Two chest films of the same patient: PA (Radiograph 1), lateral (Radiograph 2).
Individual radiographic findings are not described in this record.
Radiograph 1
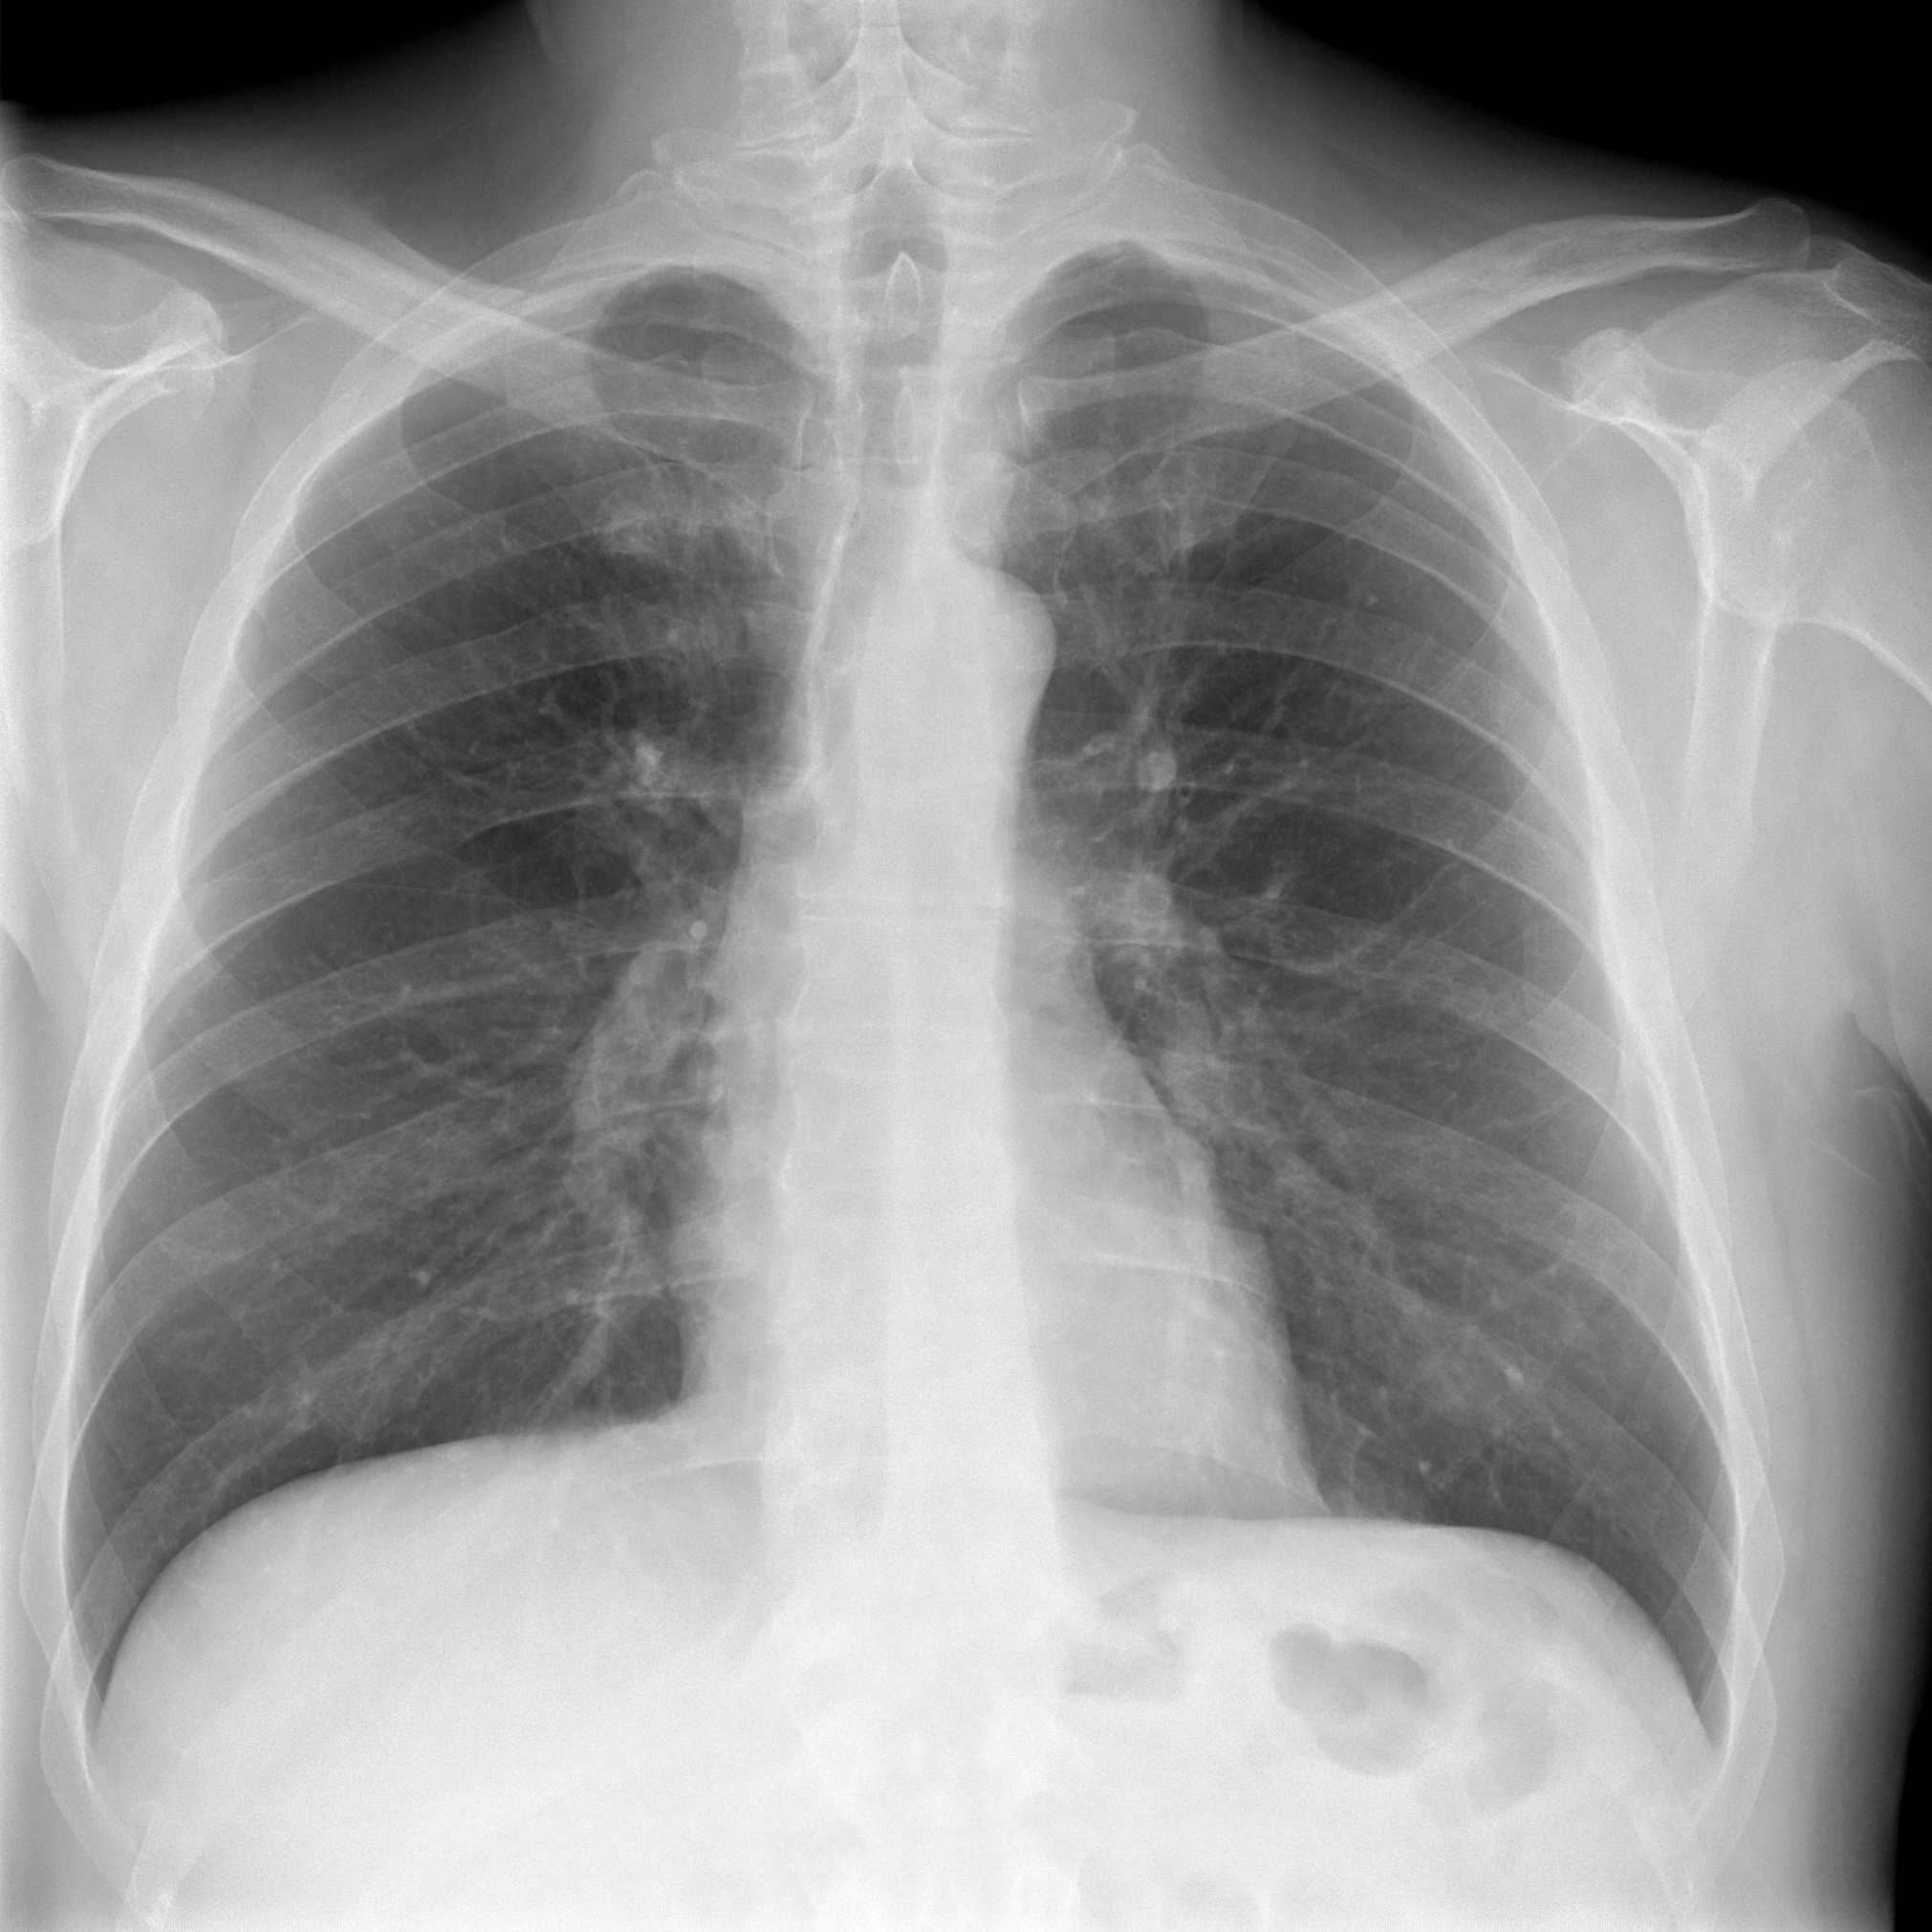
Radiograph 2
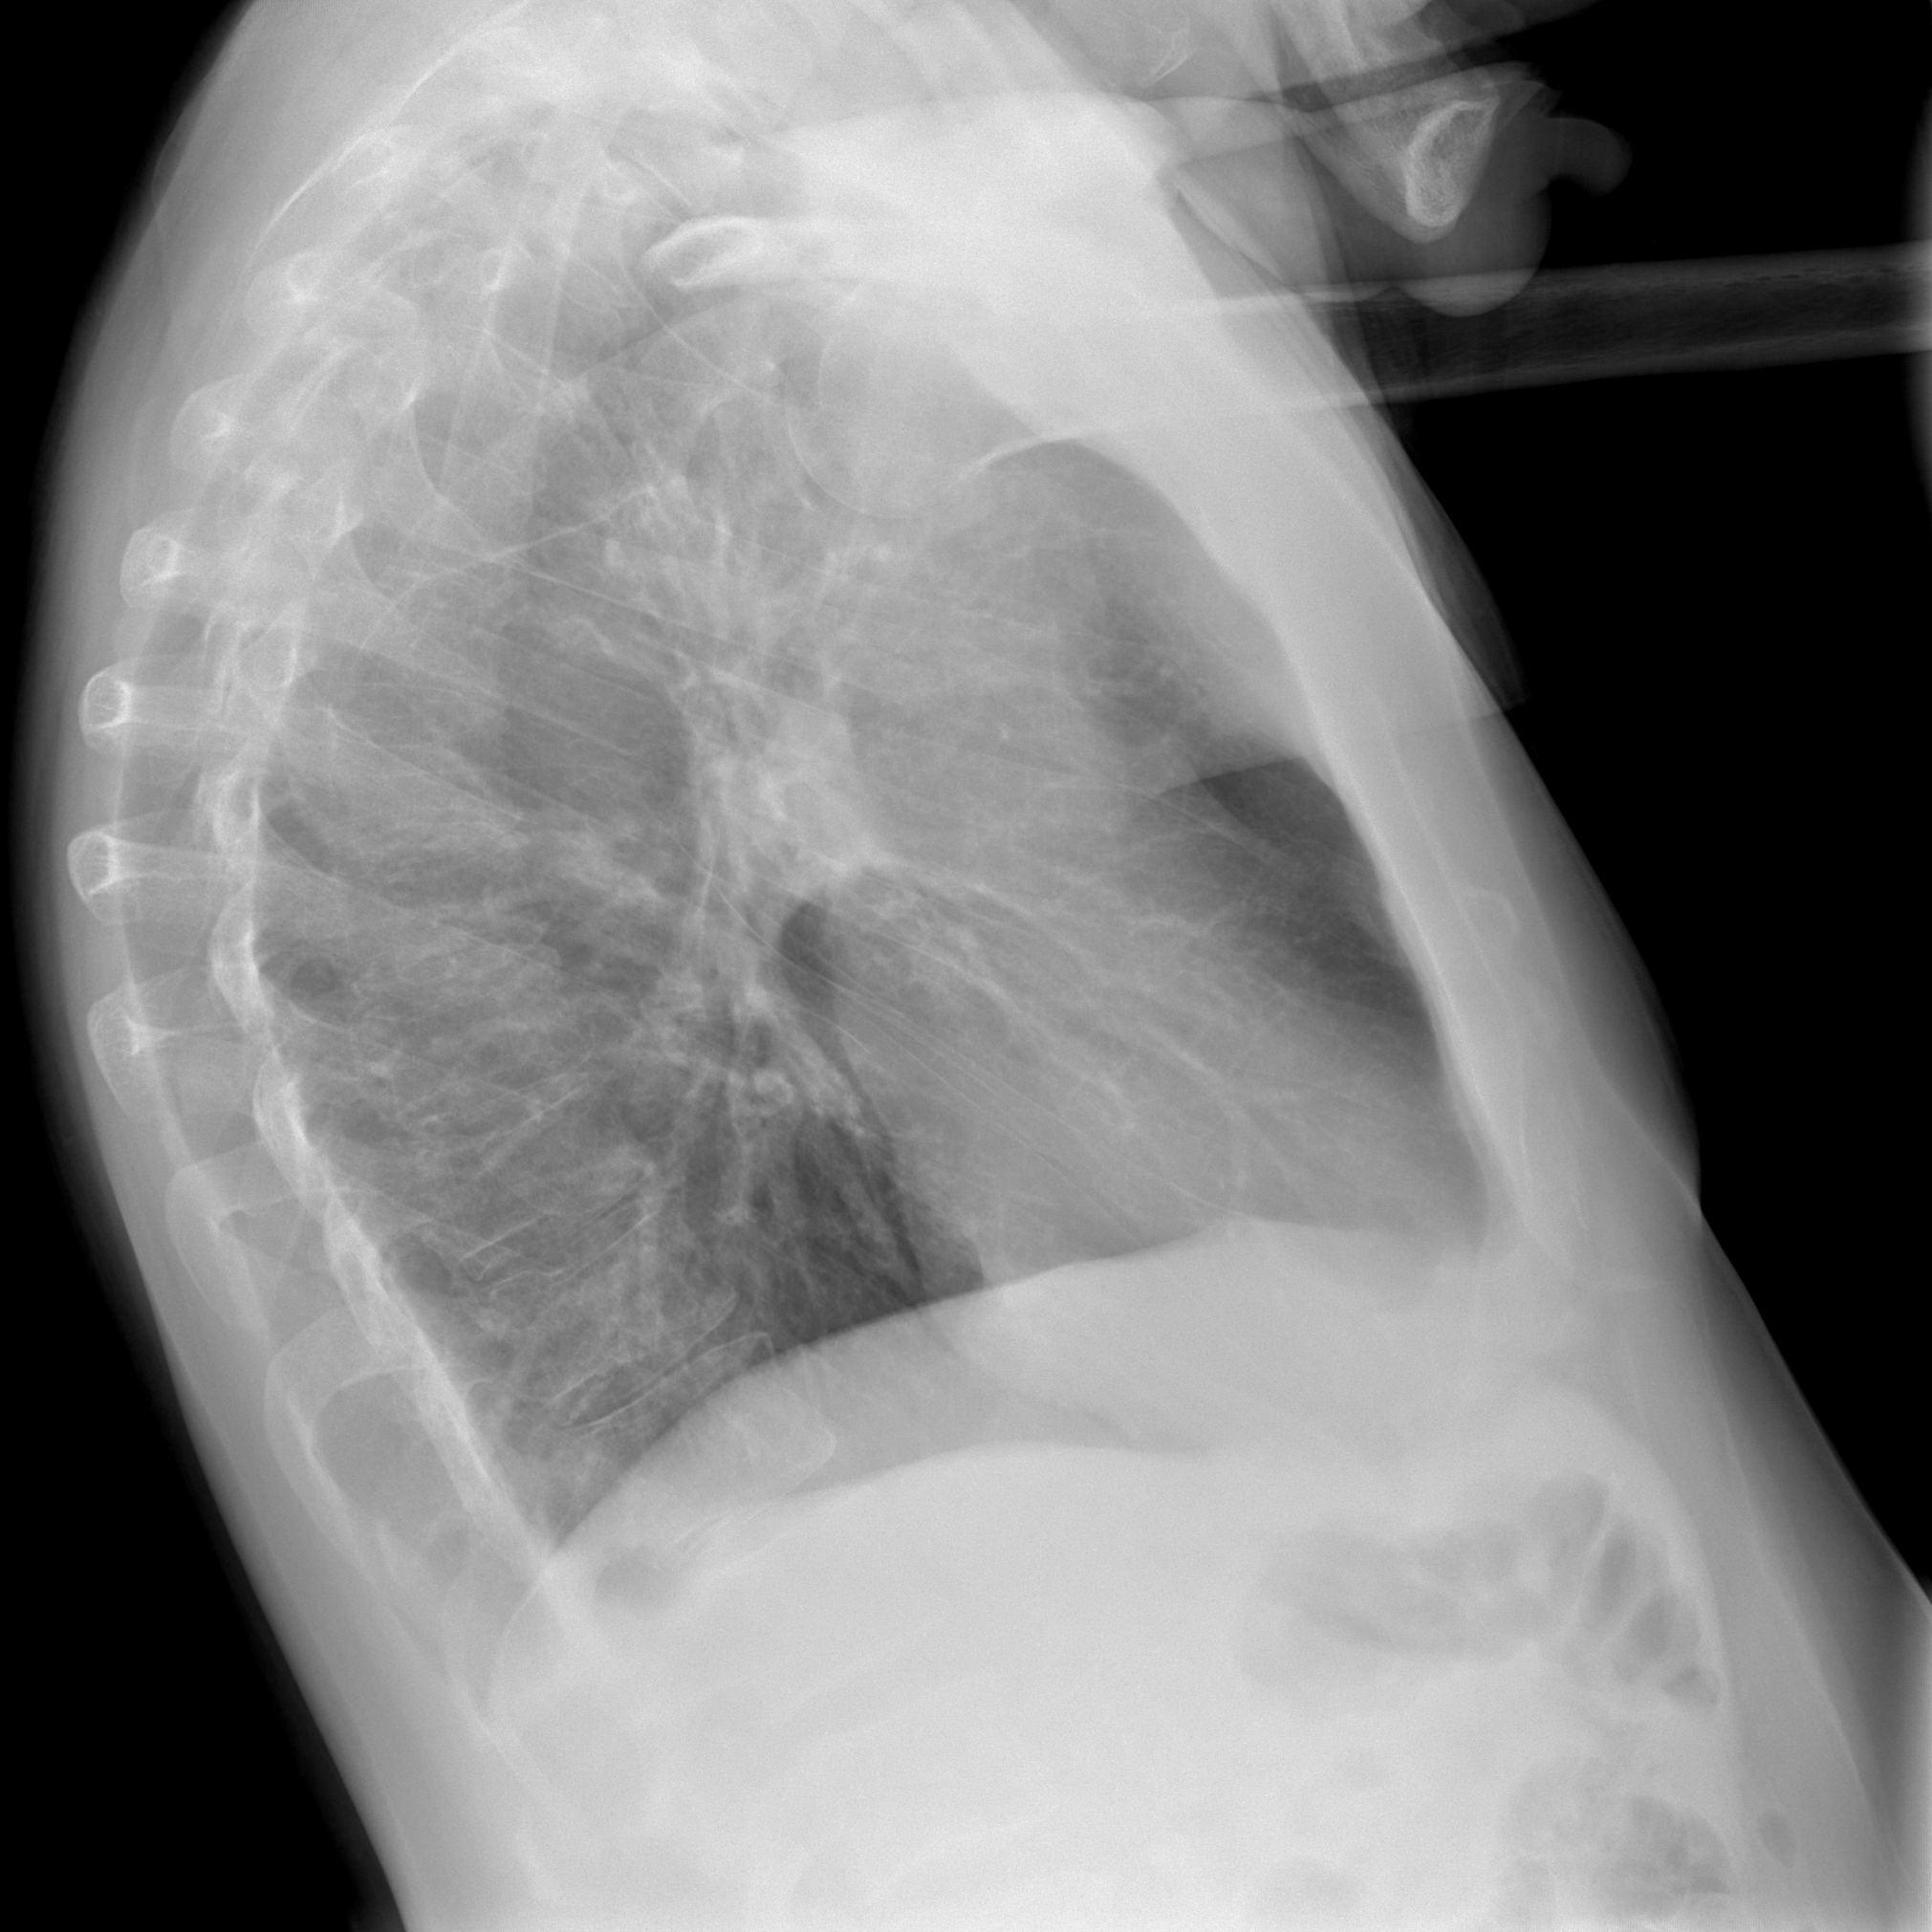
The patient tested negative for COVID-19 on a nasopharyngeal swab.
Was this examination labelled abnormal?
No. The examination was classed as showing no apparent lung pathology.